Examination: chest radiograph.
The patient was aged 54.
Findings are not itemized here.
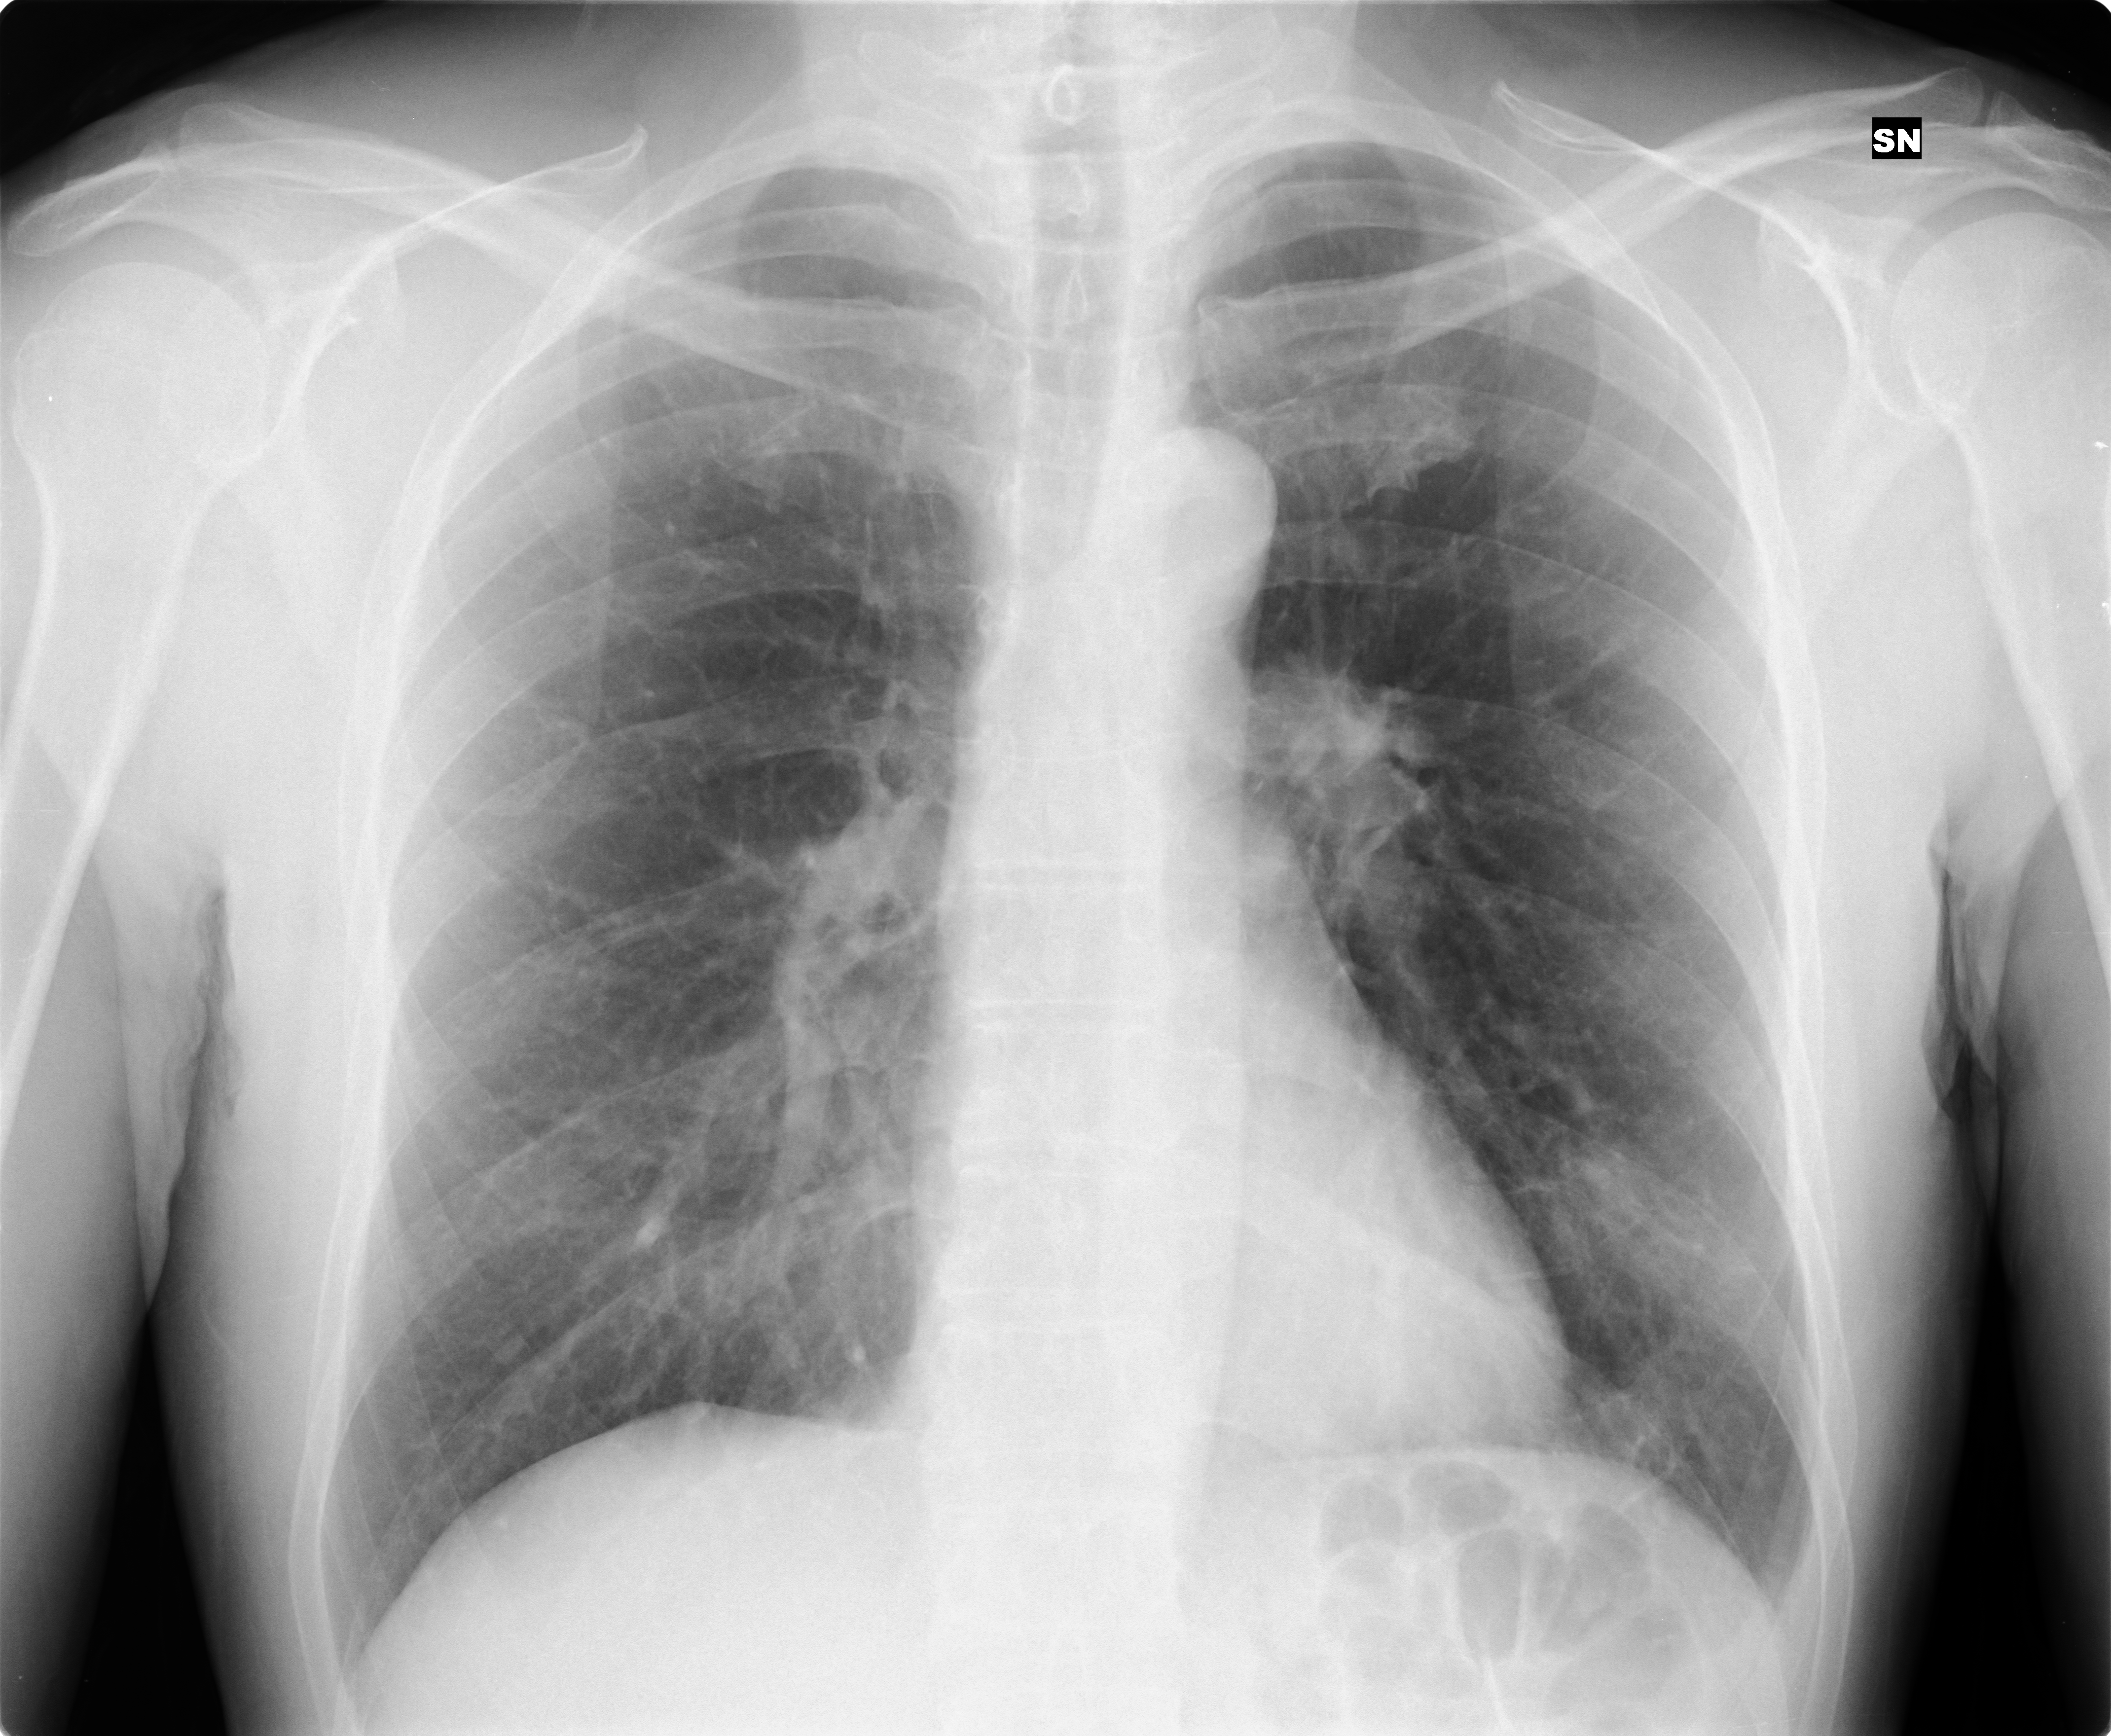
{"sex": "male", "covid19_swab": "positive", "radiologist_review": "no apparent lung abnormality"}